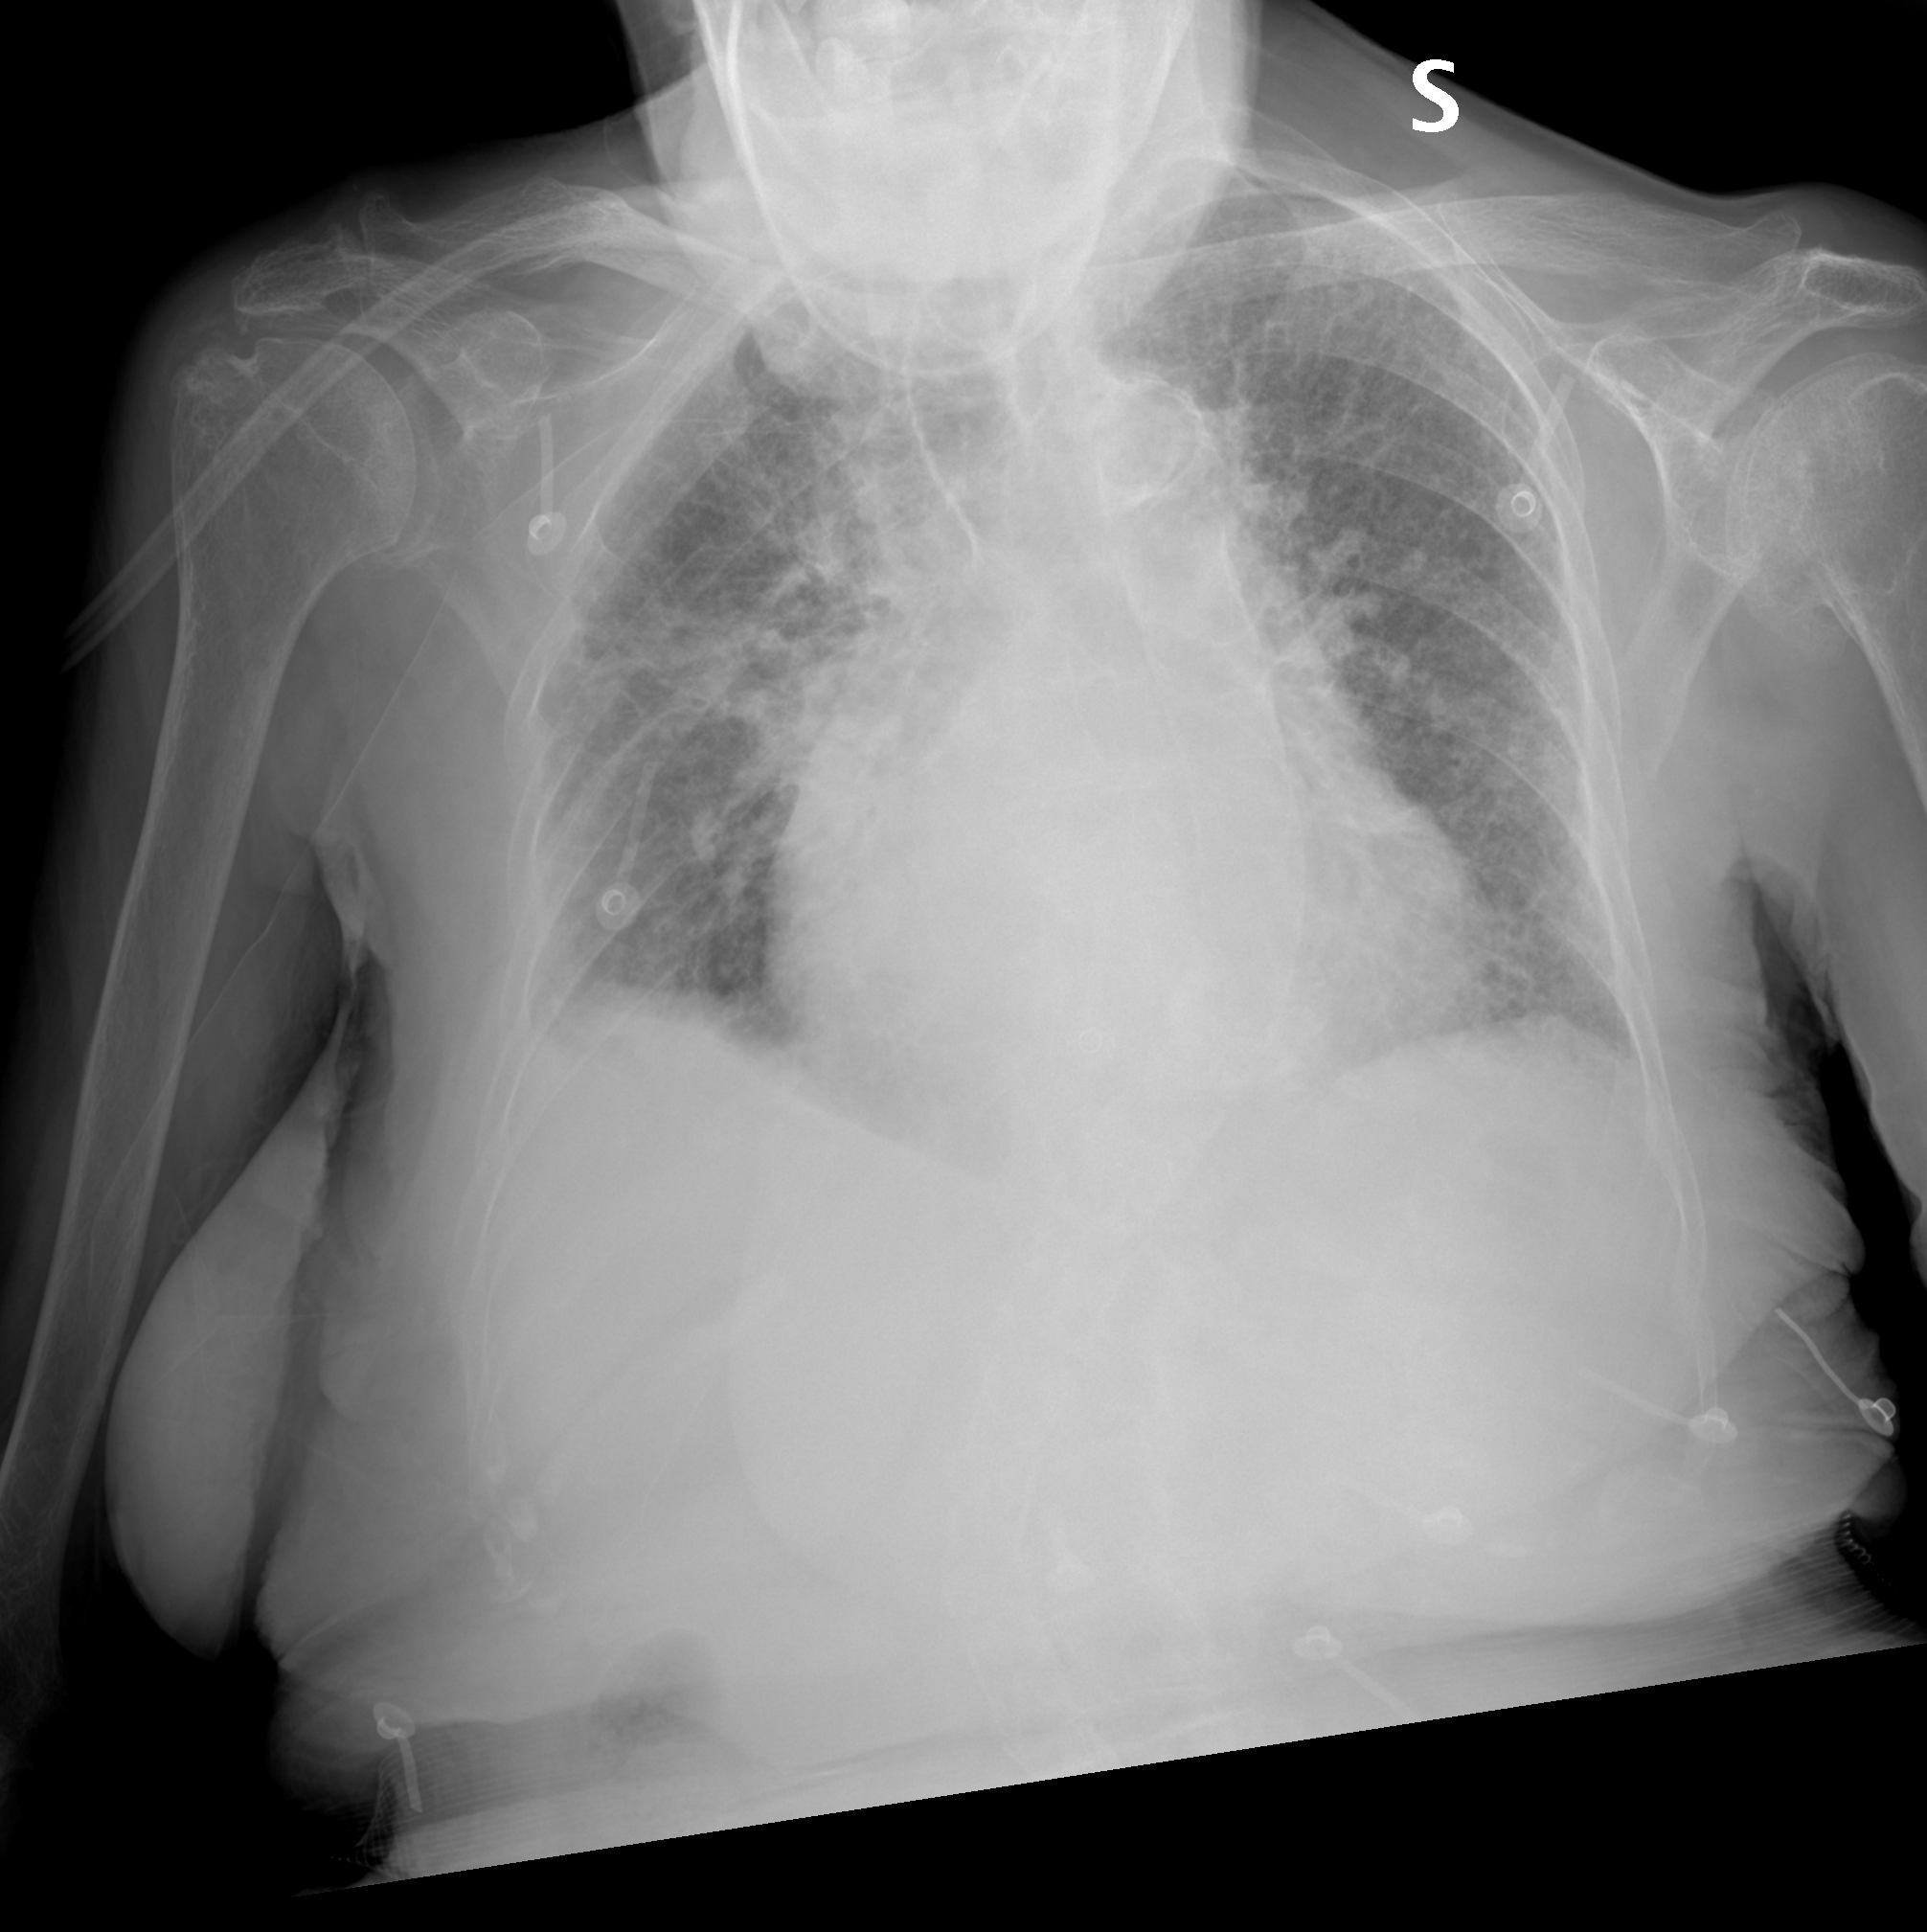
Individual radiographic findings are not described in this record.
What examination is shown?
Plain film of the chest, anteroposterior (AP) view.
A nasopharyngeal swab confirmed SARS-CoV-2 infection in this patient.